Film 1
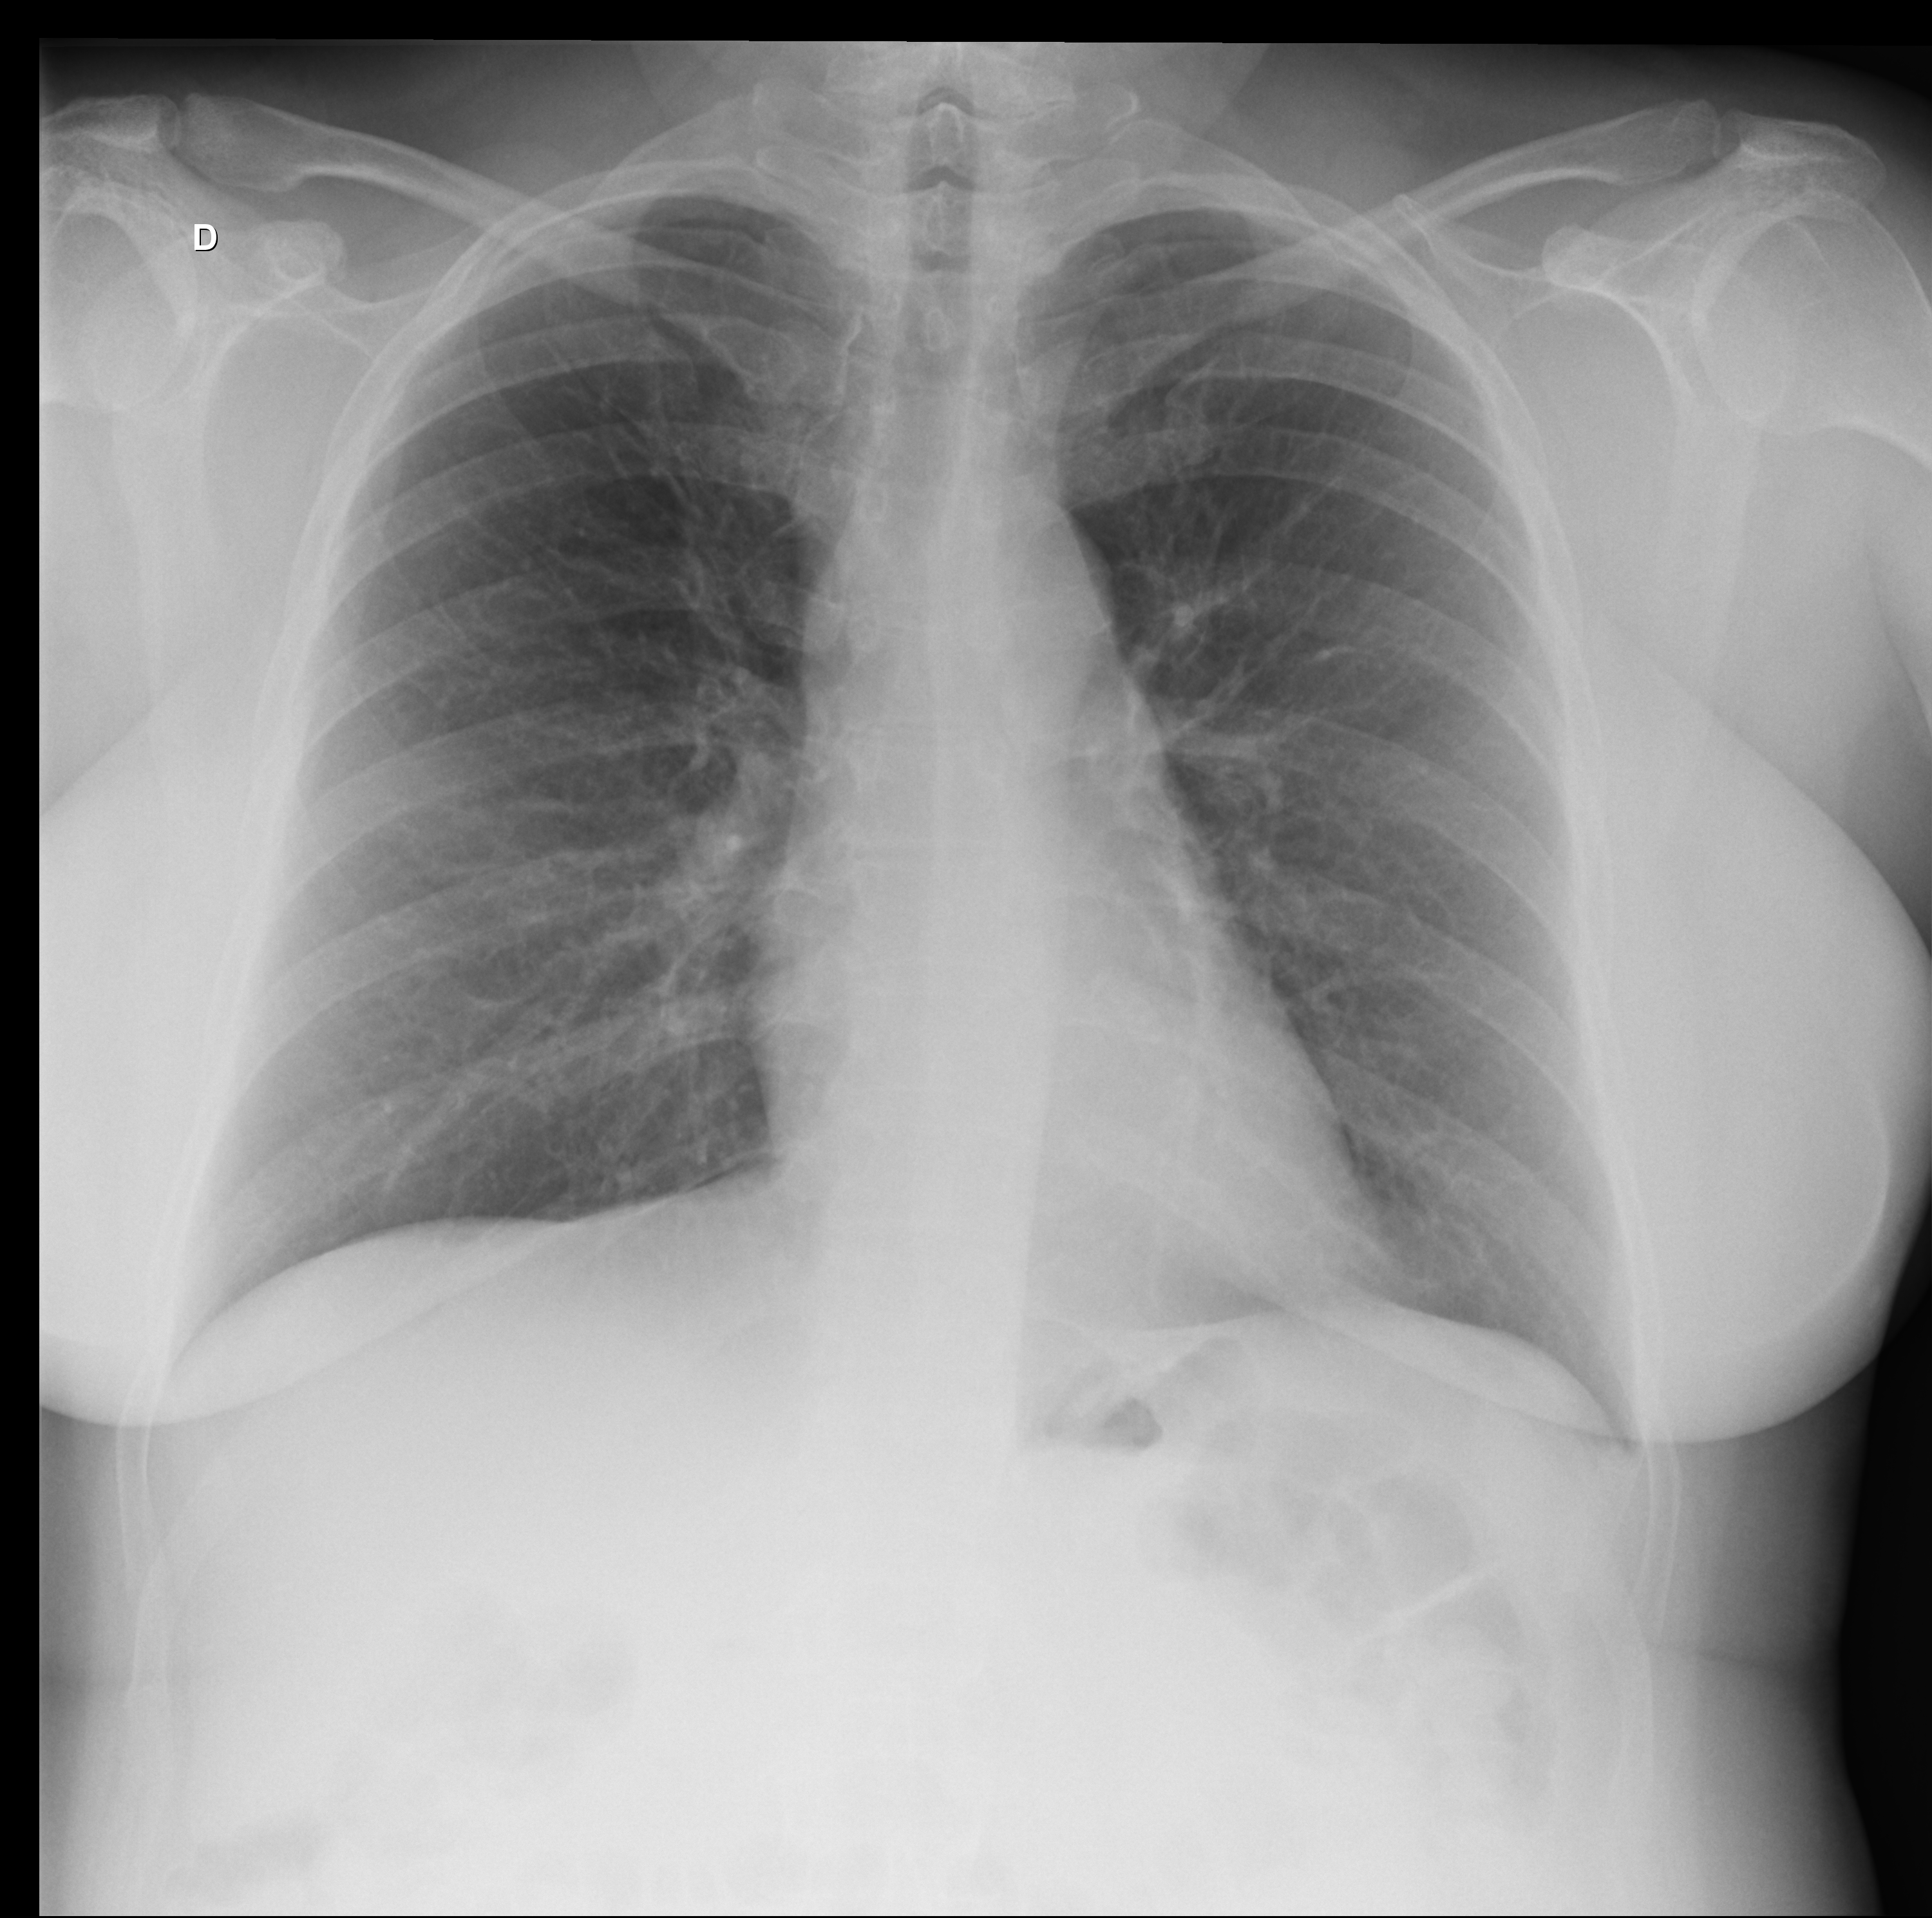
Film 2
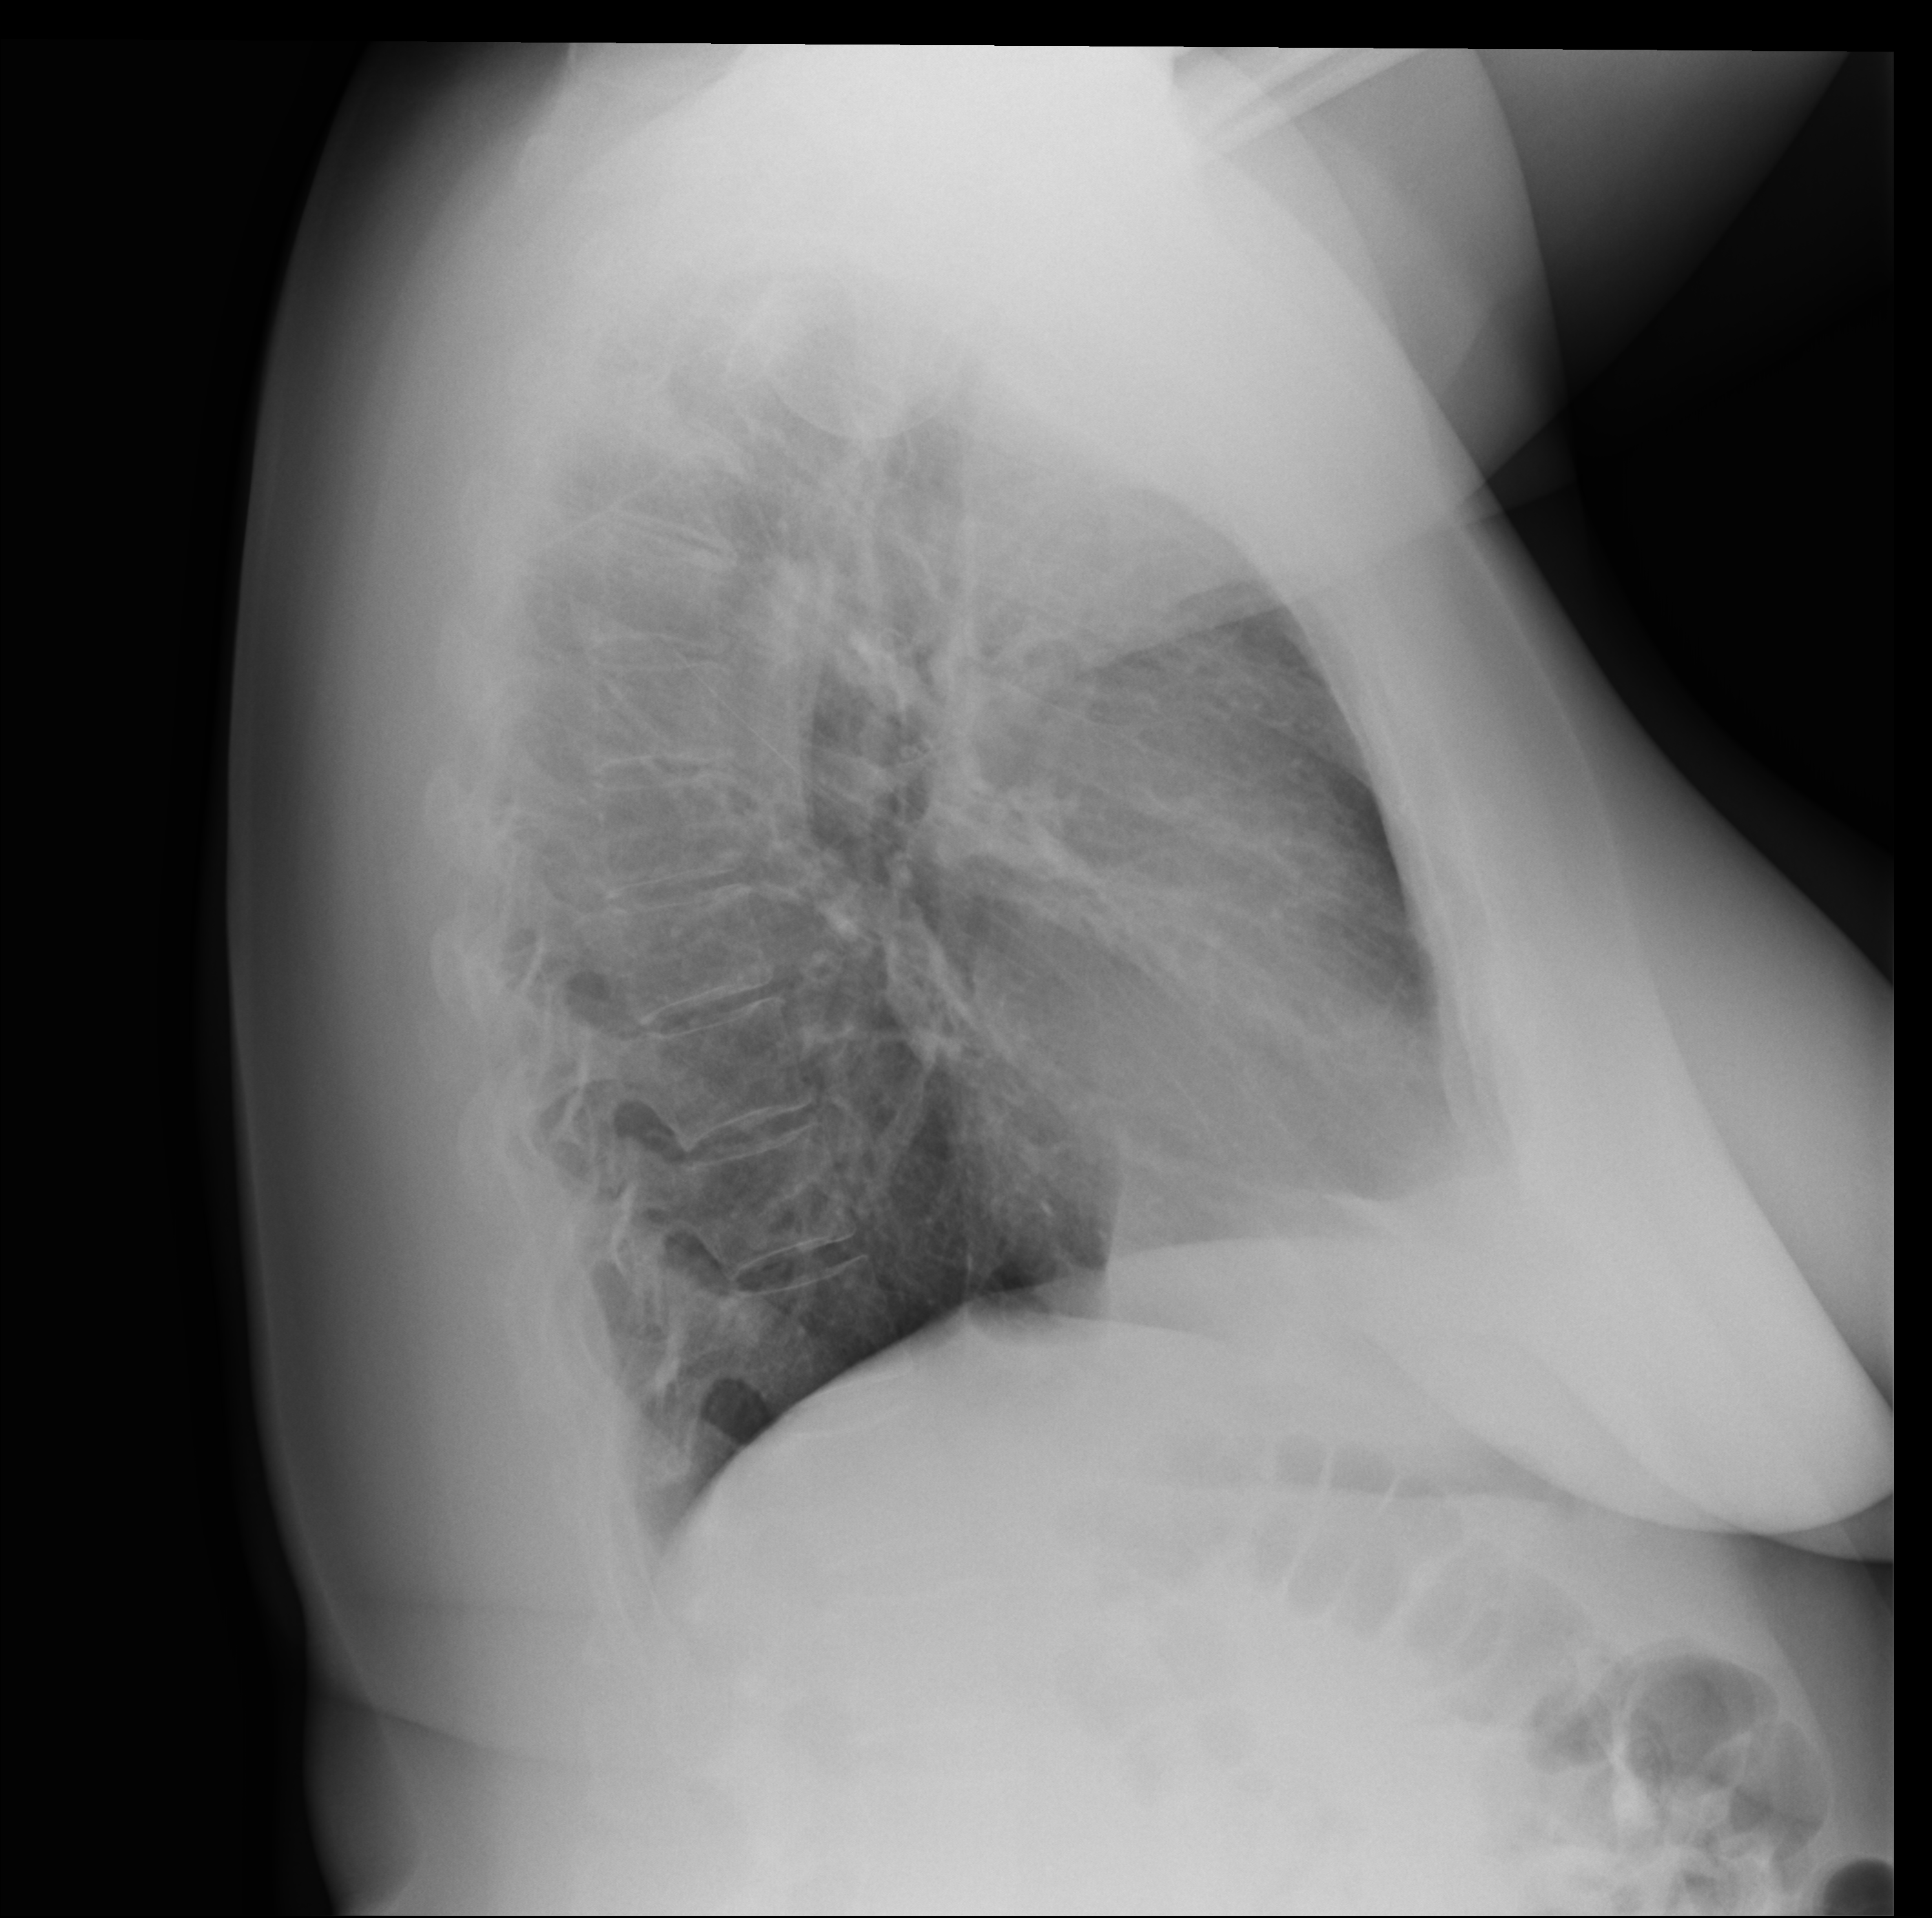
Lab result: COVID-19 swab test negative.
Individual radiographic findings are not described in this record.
Chest X-ray, two images: PA (Film 1), lateral (Film 2).
According to the record, there is no apparent lung pathology.